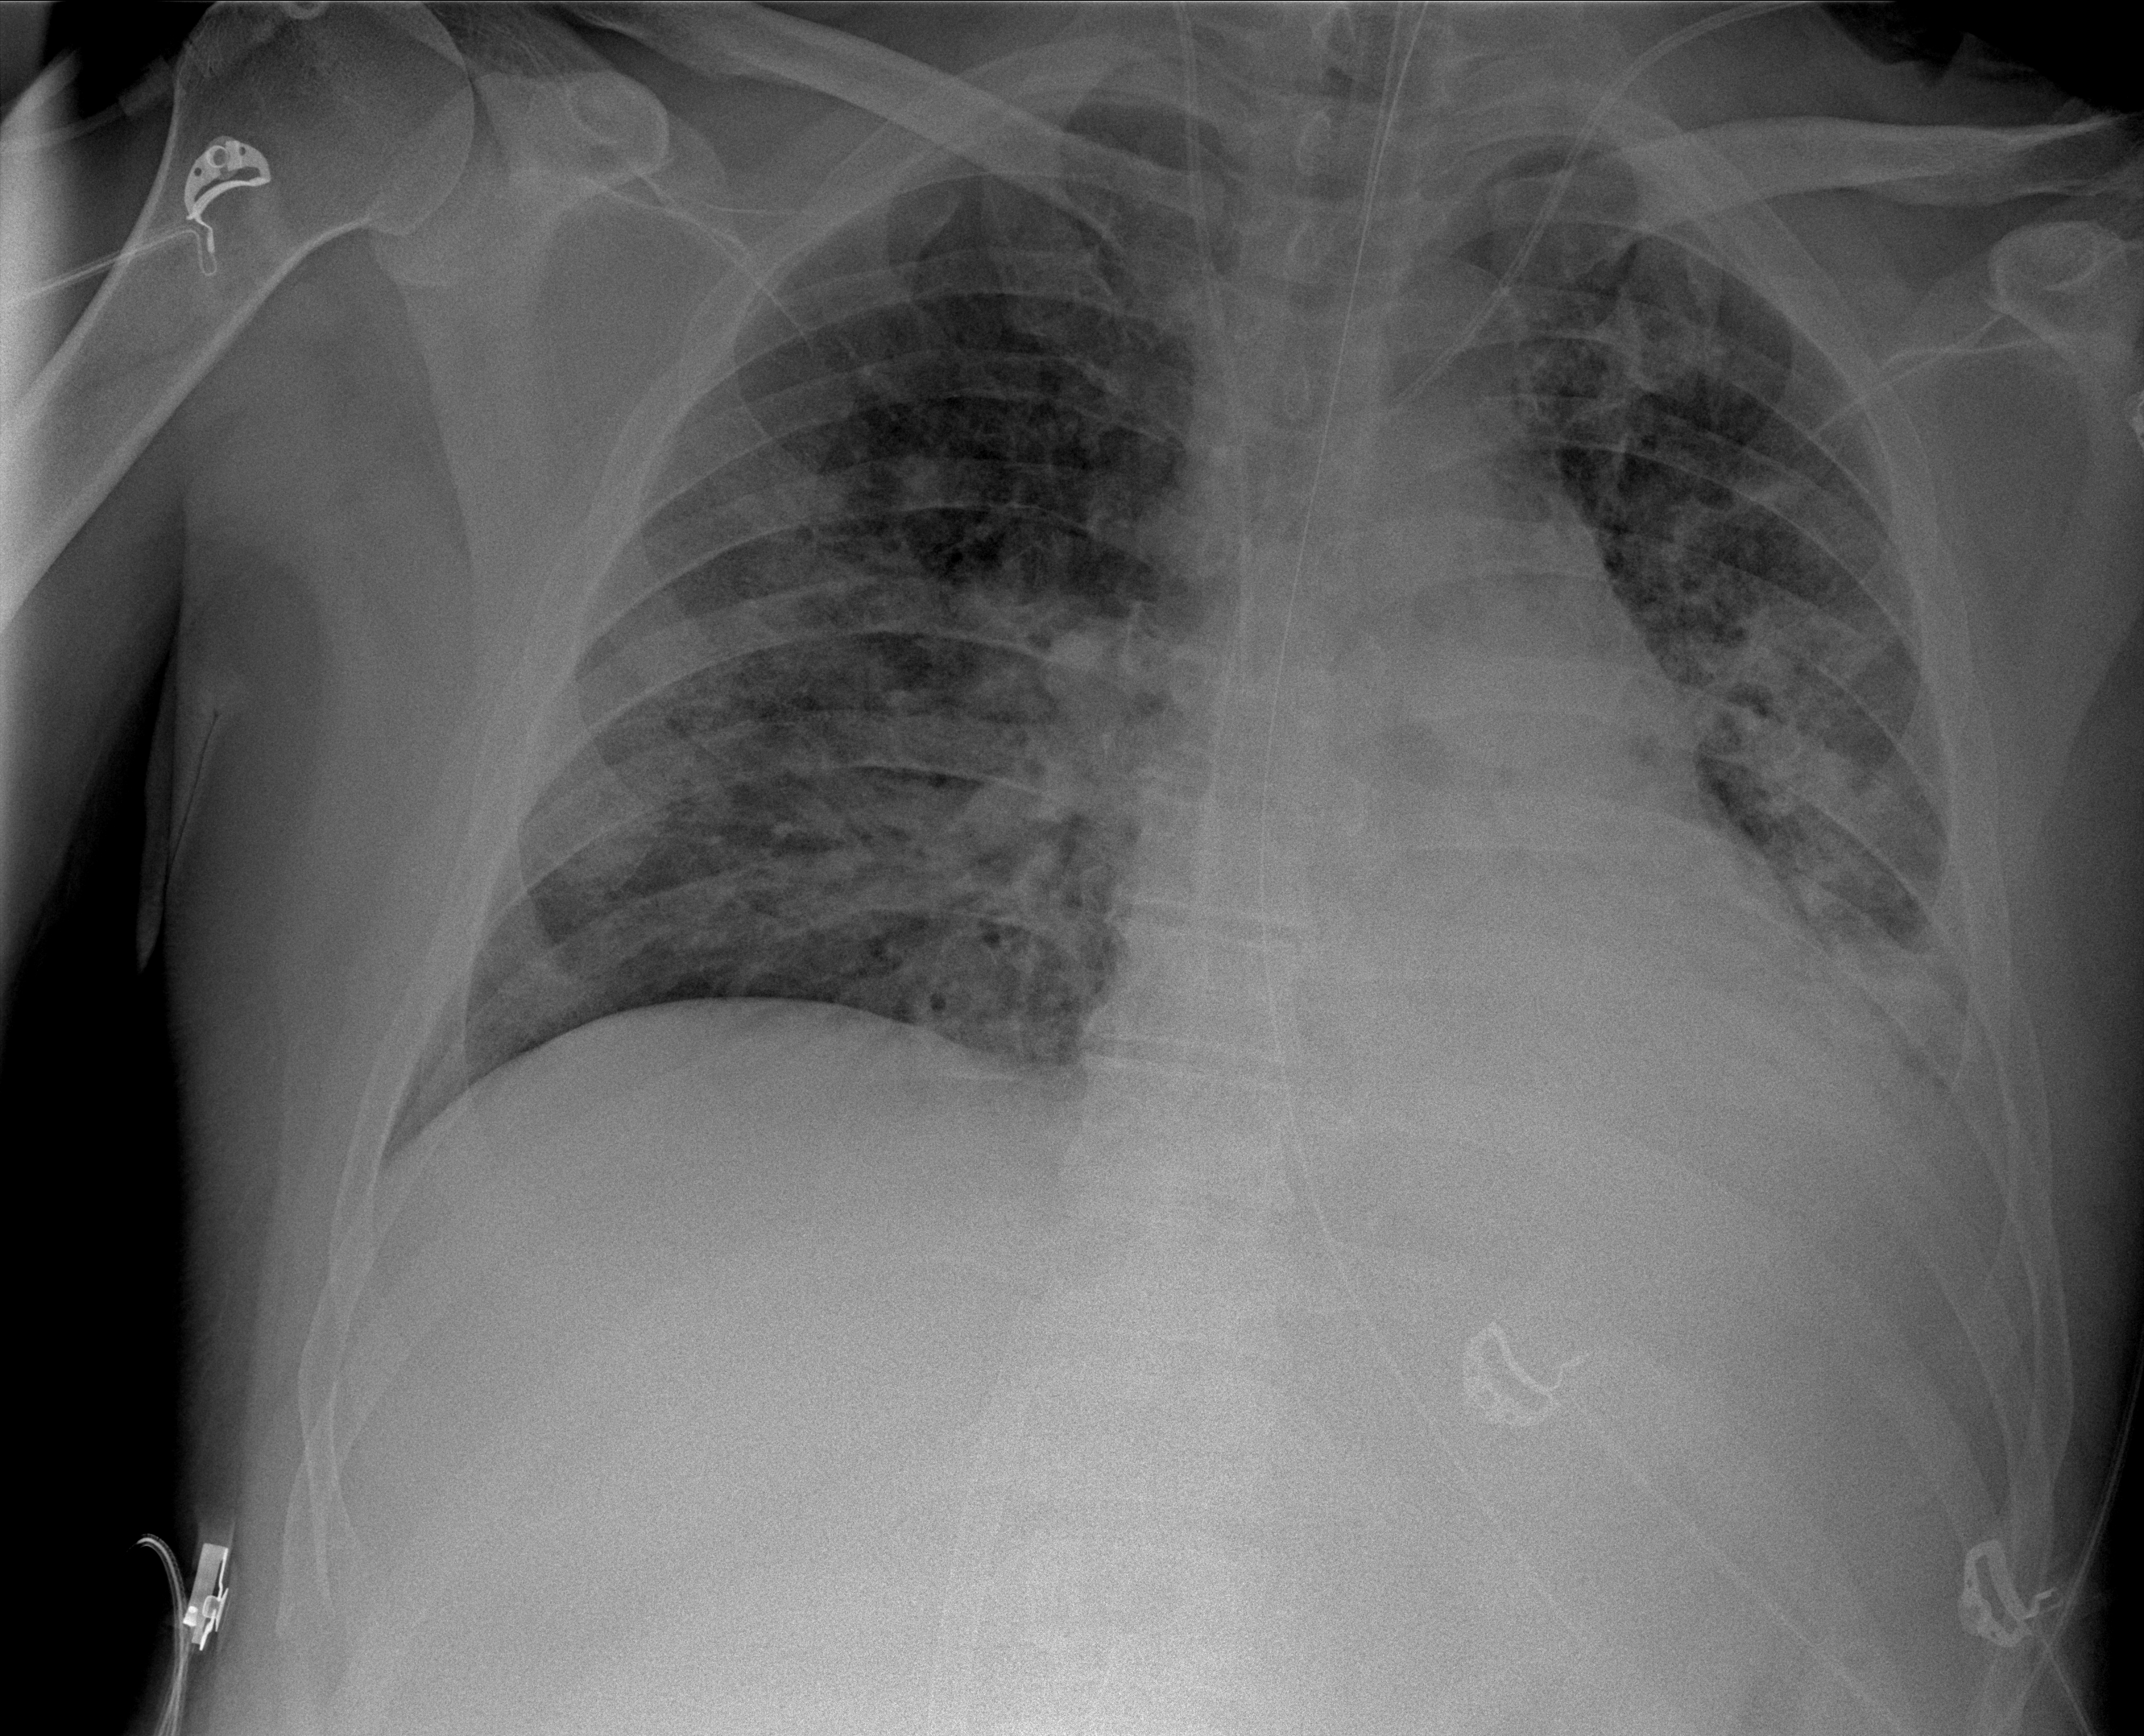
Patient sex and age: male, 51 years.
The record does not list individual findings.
This is a chest radiograph in the AP projection.
On radiologist review, at least one radiological finding was present.
Laboratory testing of a nasopharyngeal swab was negative for SARS-CoV-2.